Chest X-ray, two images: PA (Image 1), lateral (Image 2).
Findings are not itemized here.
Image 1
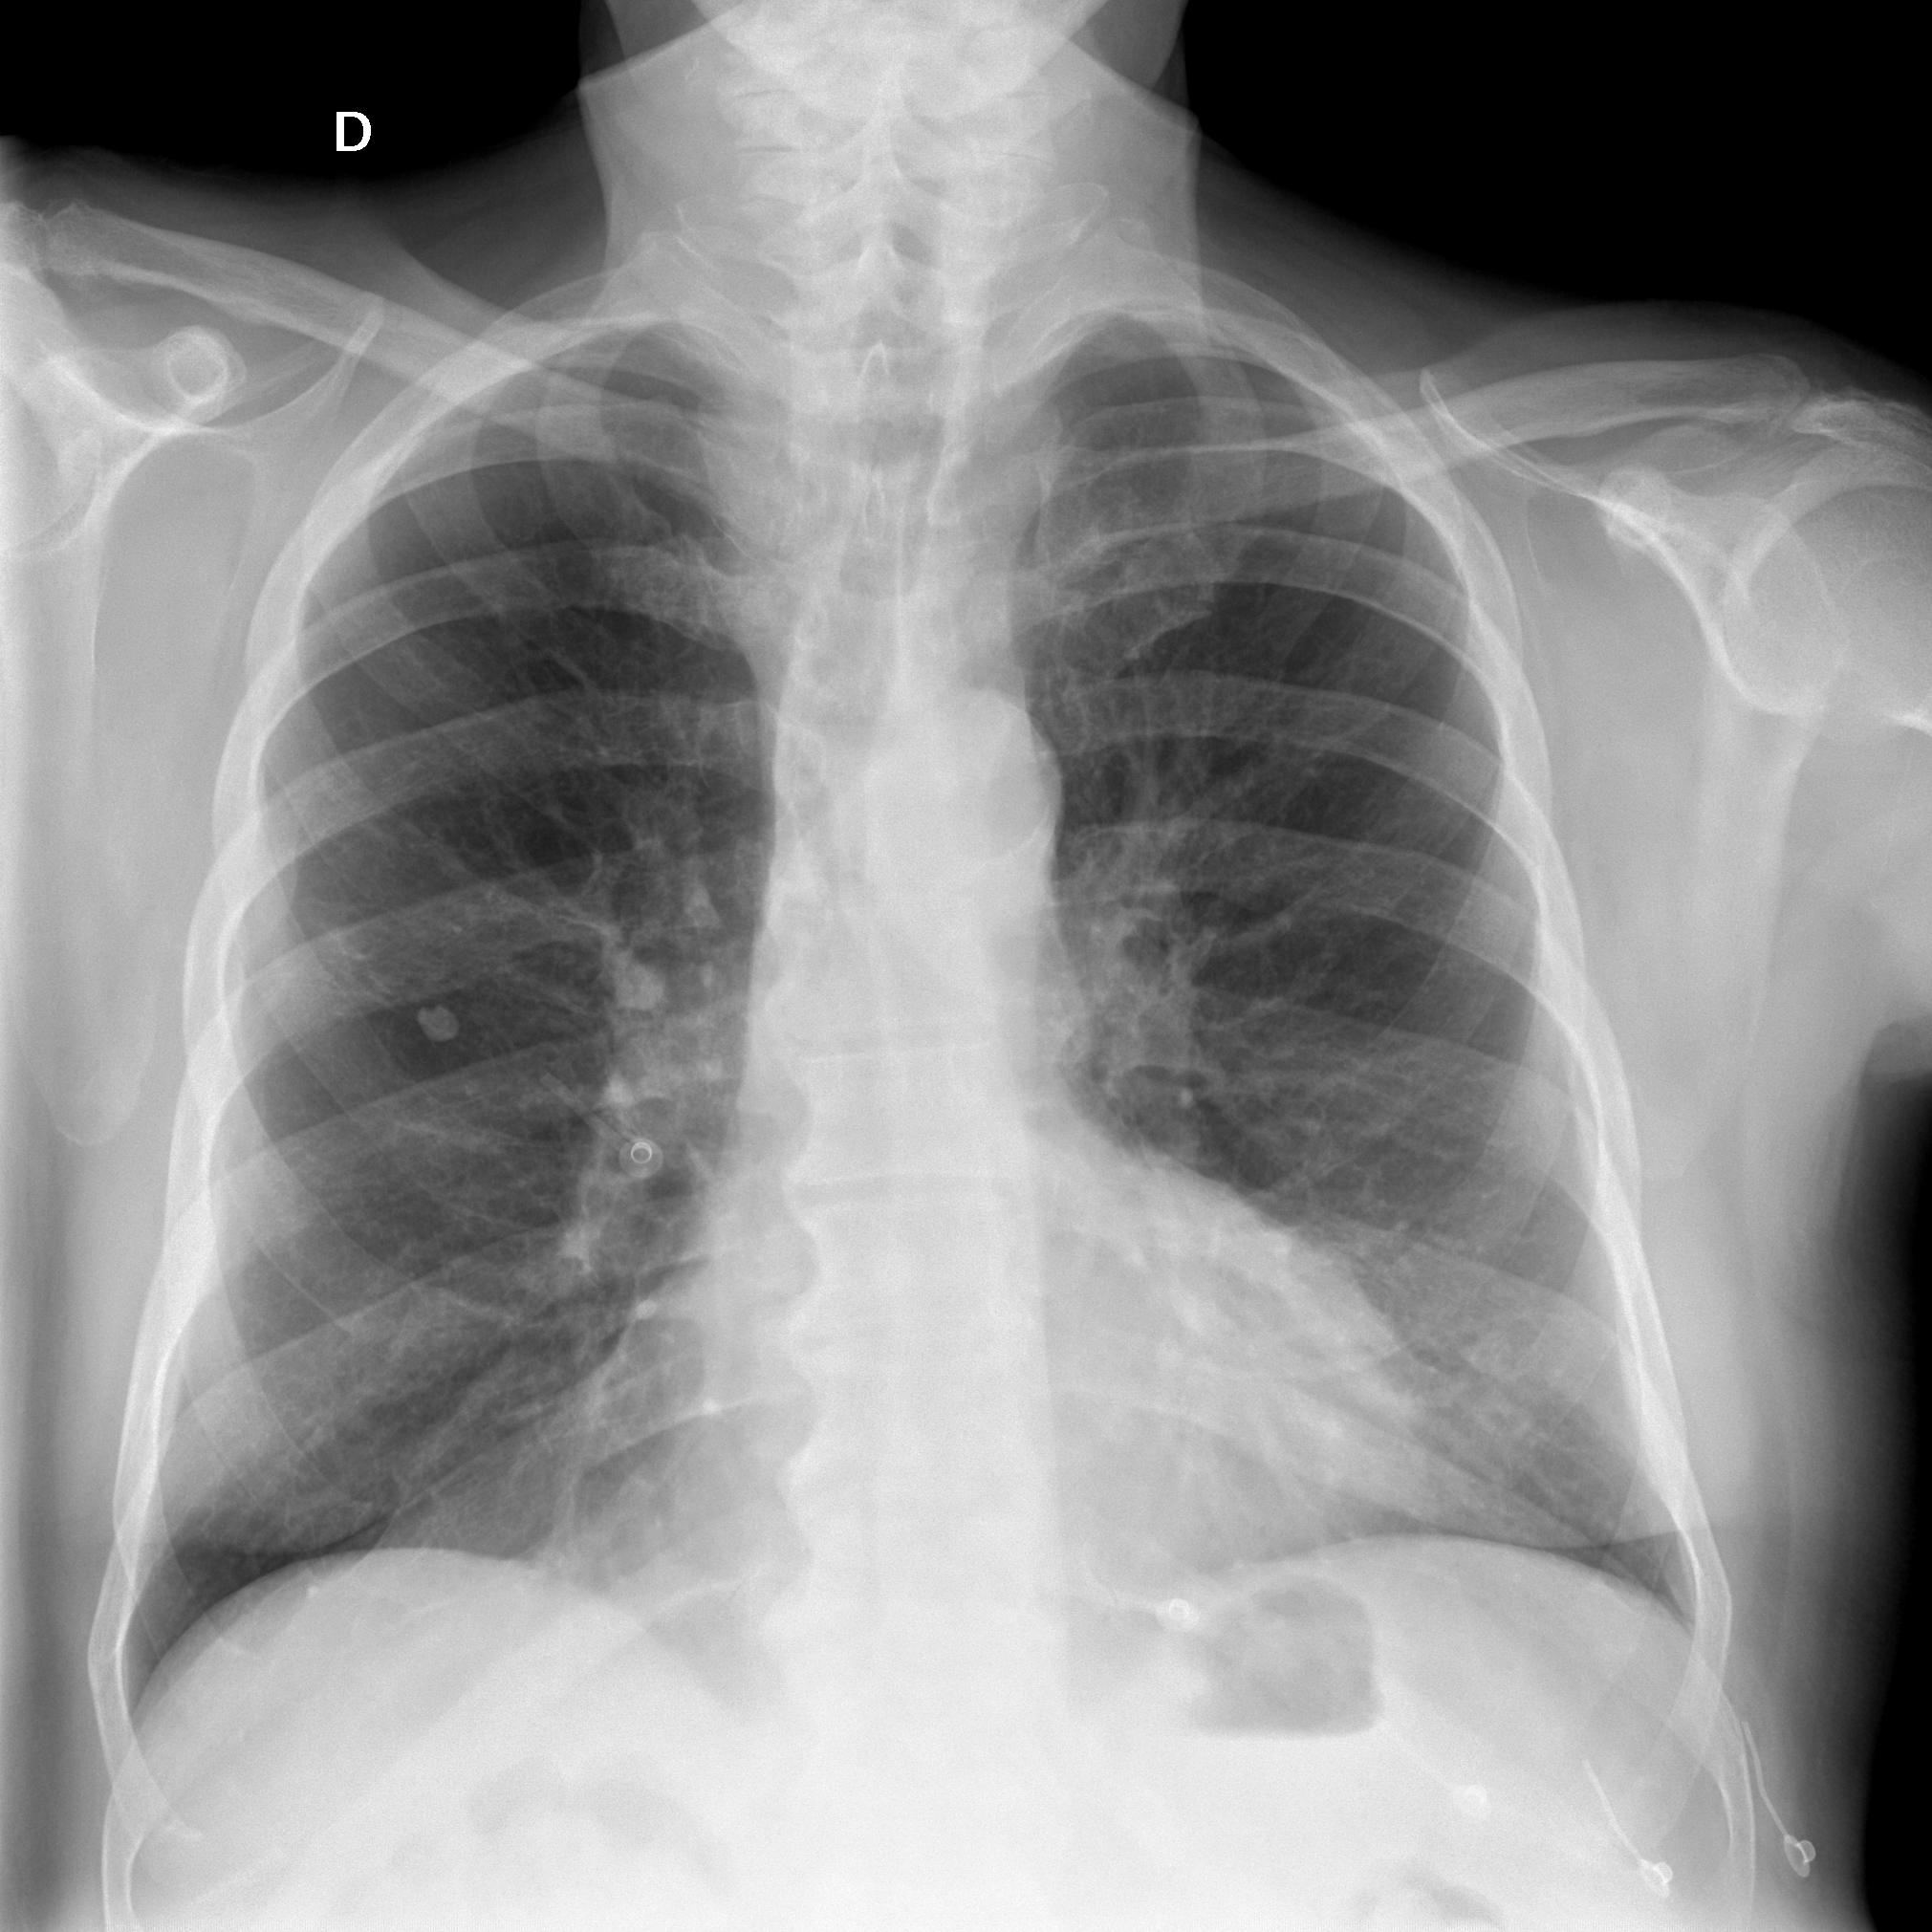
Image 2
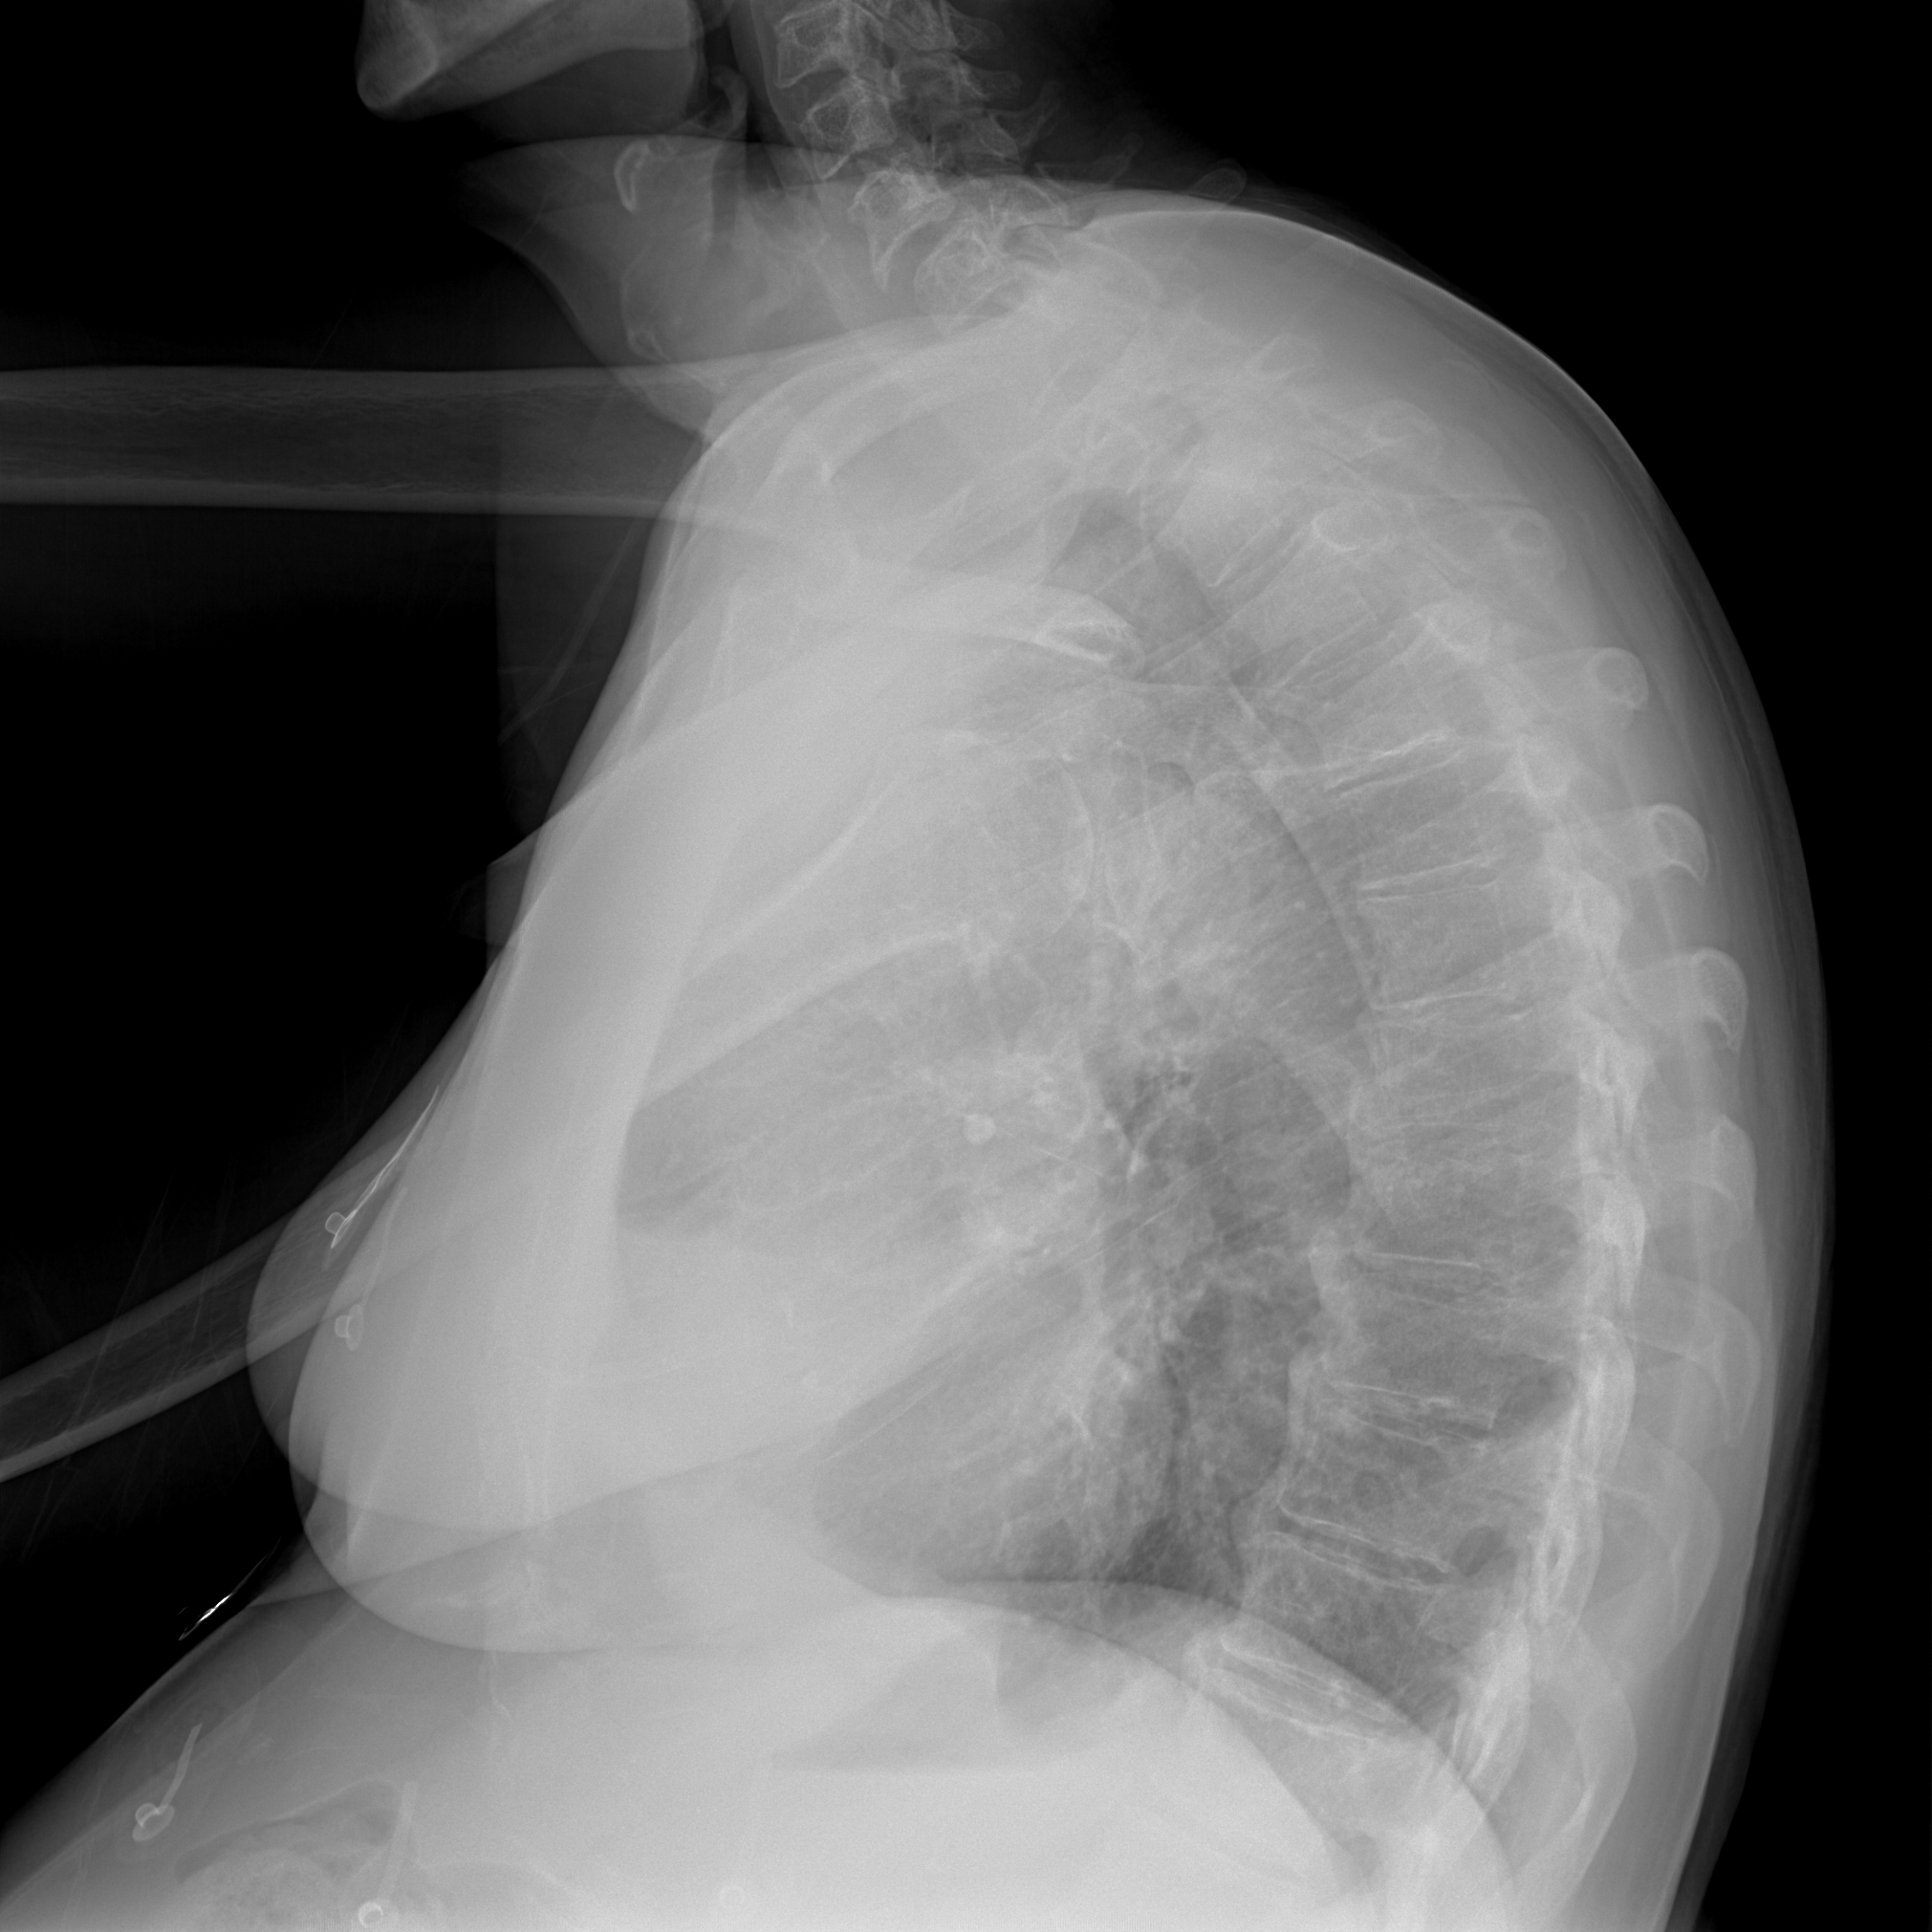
{
  "covid19_swab": "negative (virus not detected)",
  "recorded_assessment": "abnormal (finding recorded)"
}